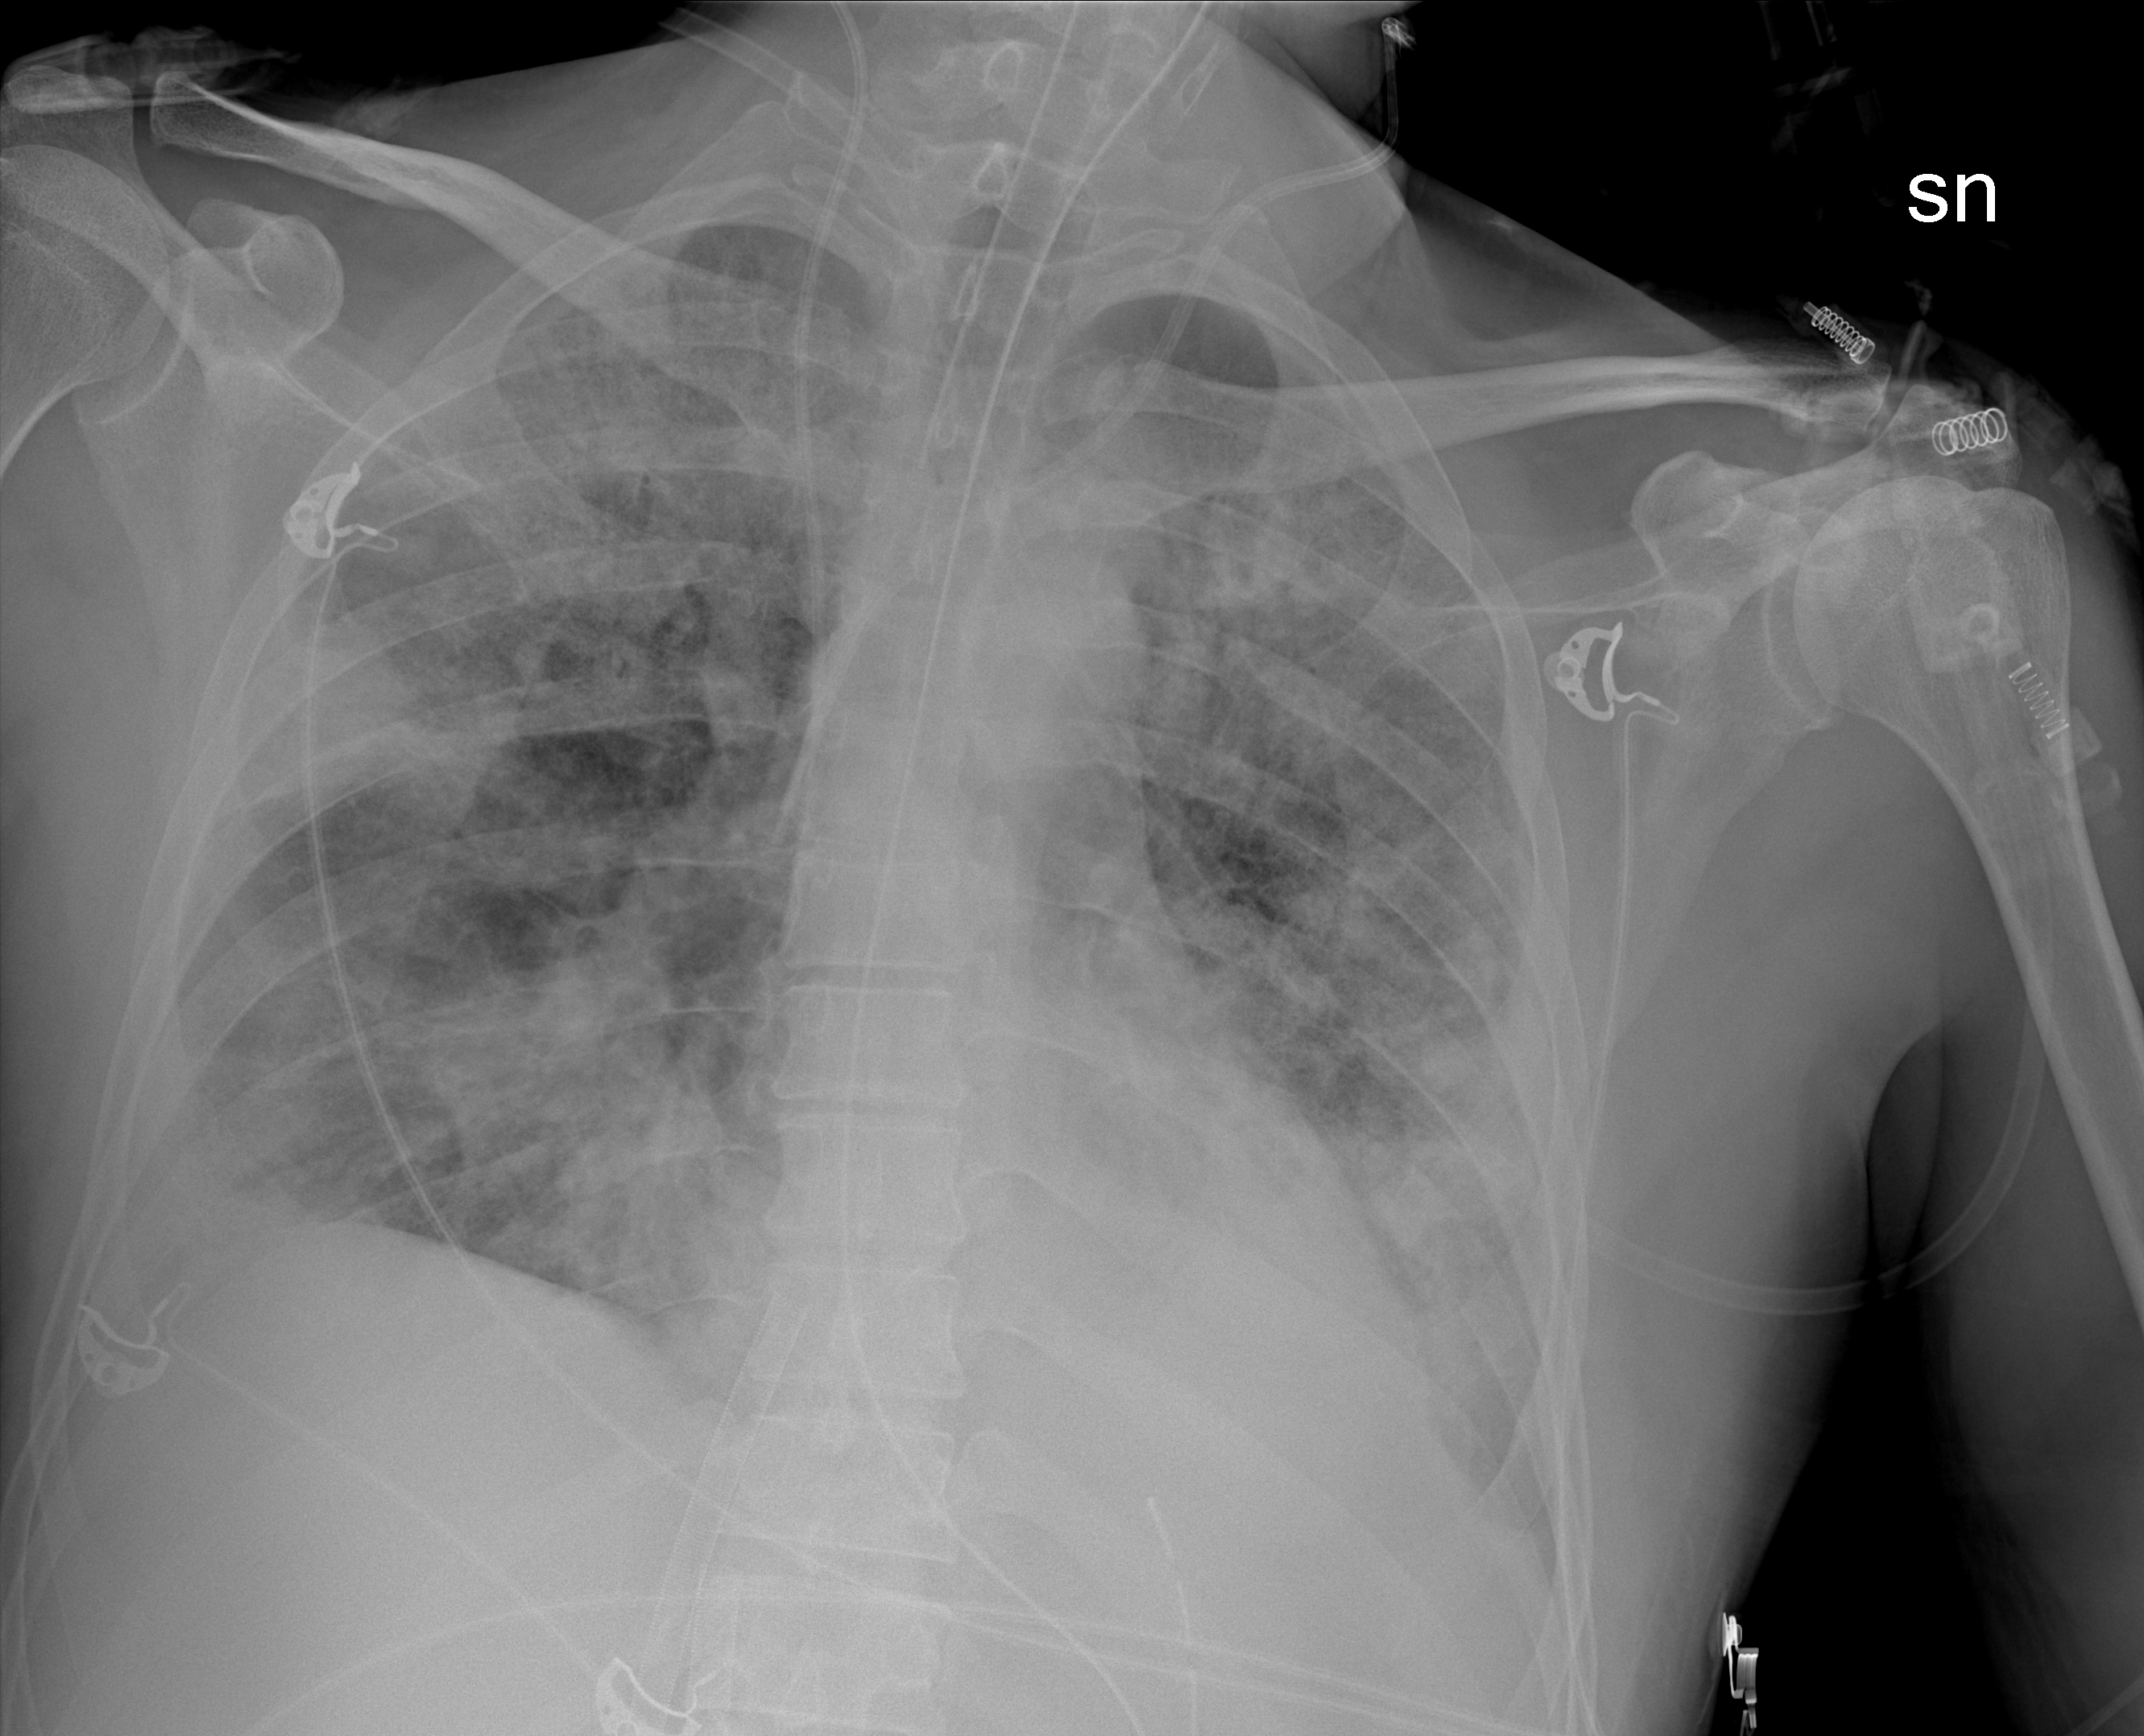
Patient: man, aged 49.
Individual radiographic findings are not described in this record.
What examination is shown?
Plain film of the chest, anteroposterior (AP) view.
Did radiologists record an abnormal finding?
Yes. Radiologists recorded an abnormal finding.
The patient's COVID-19 swab test came back positive.